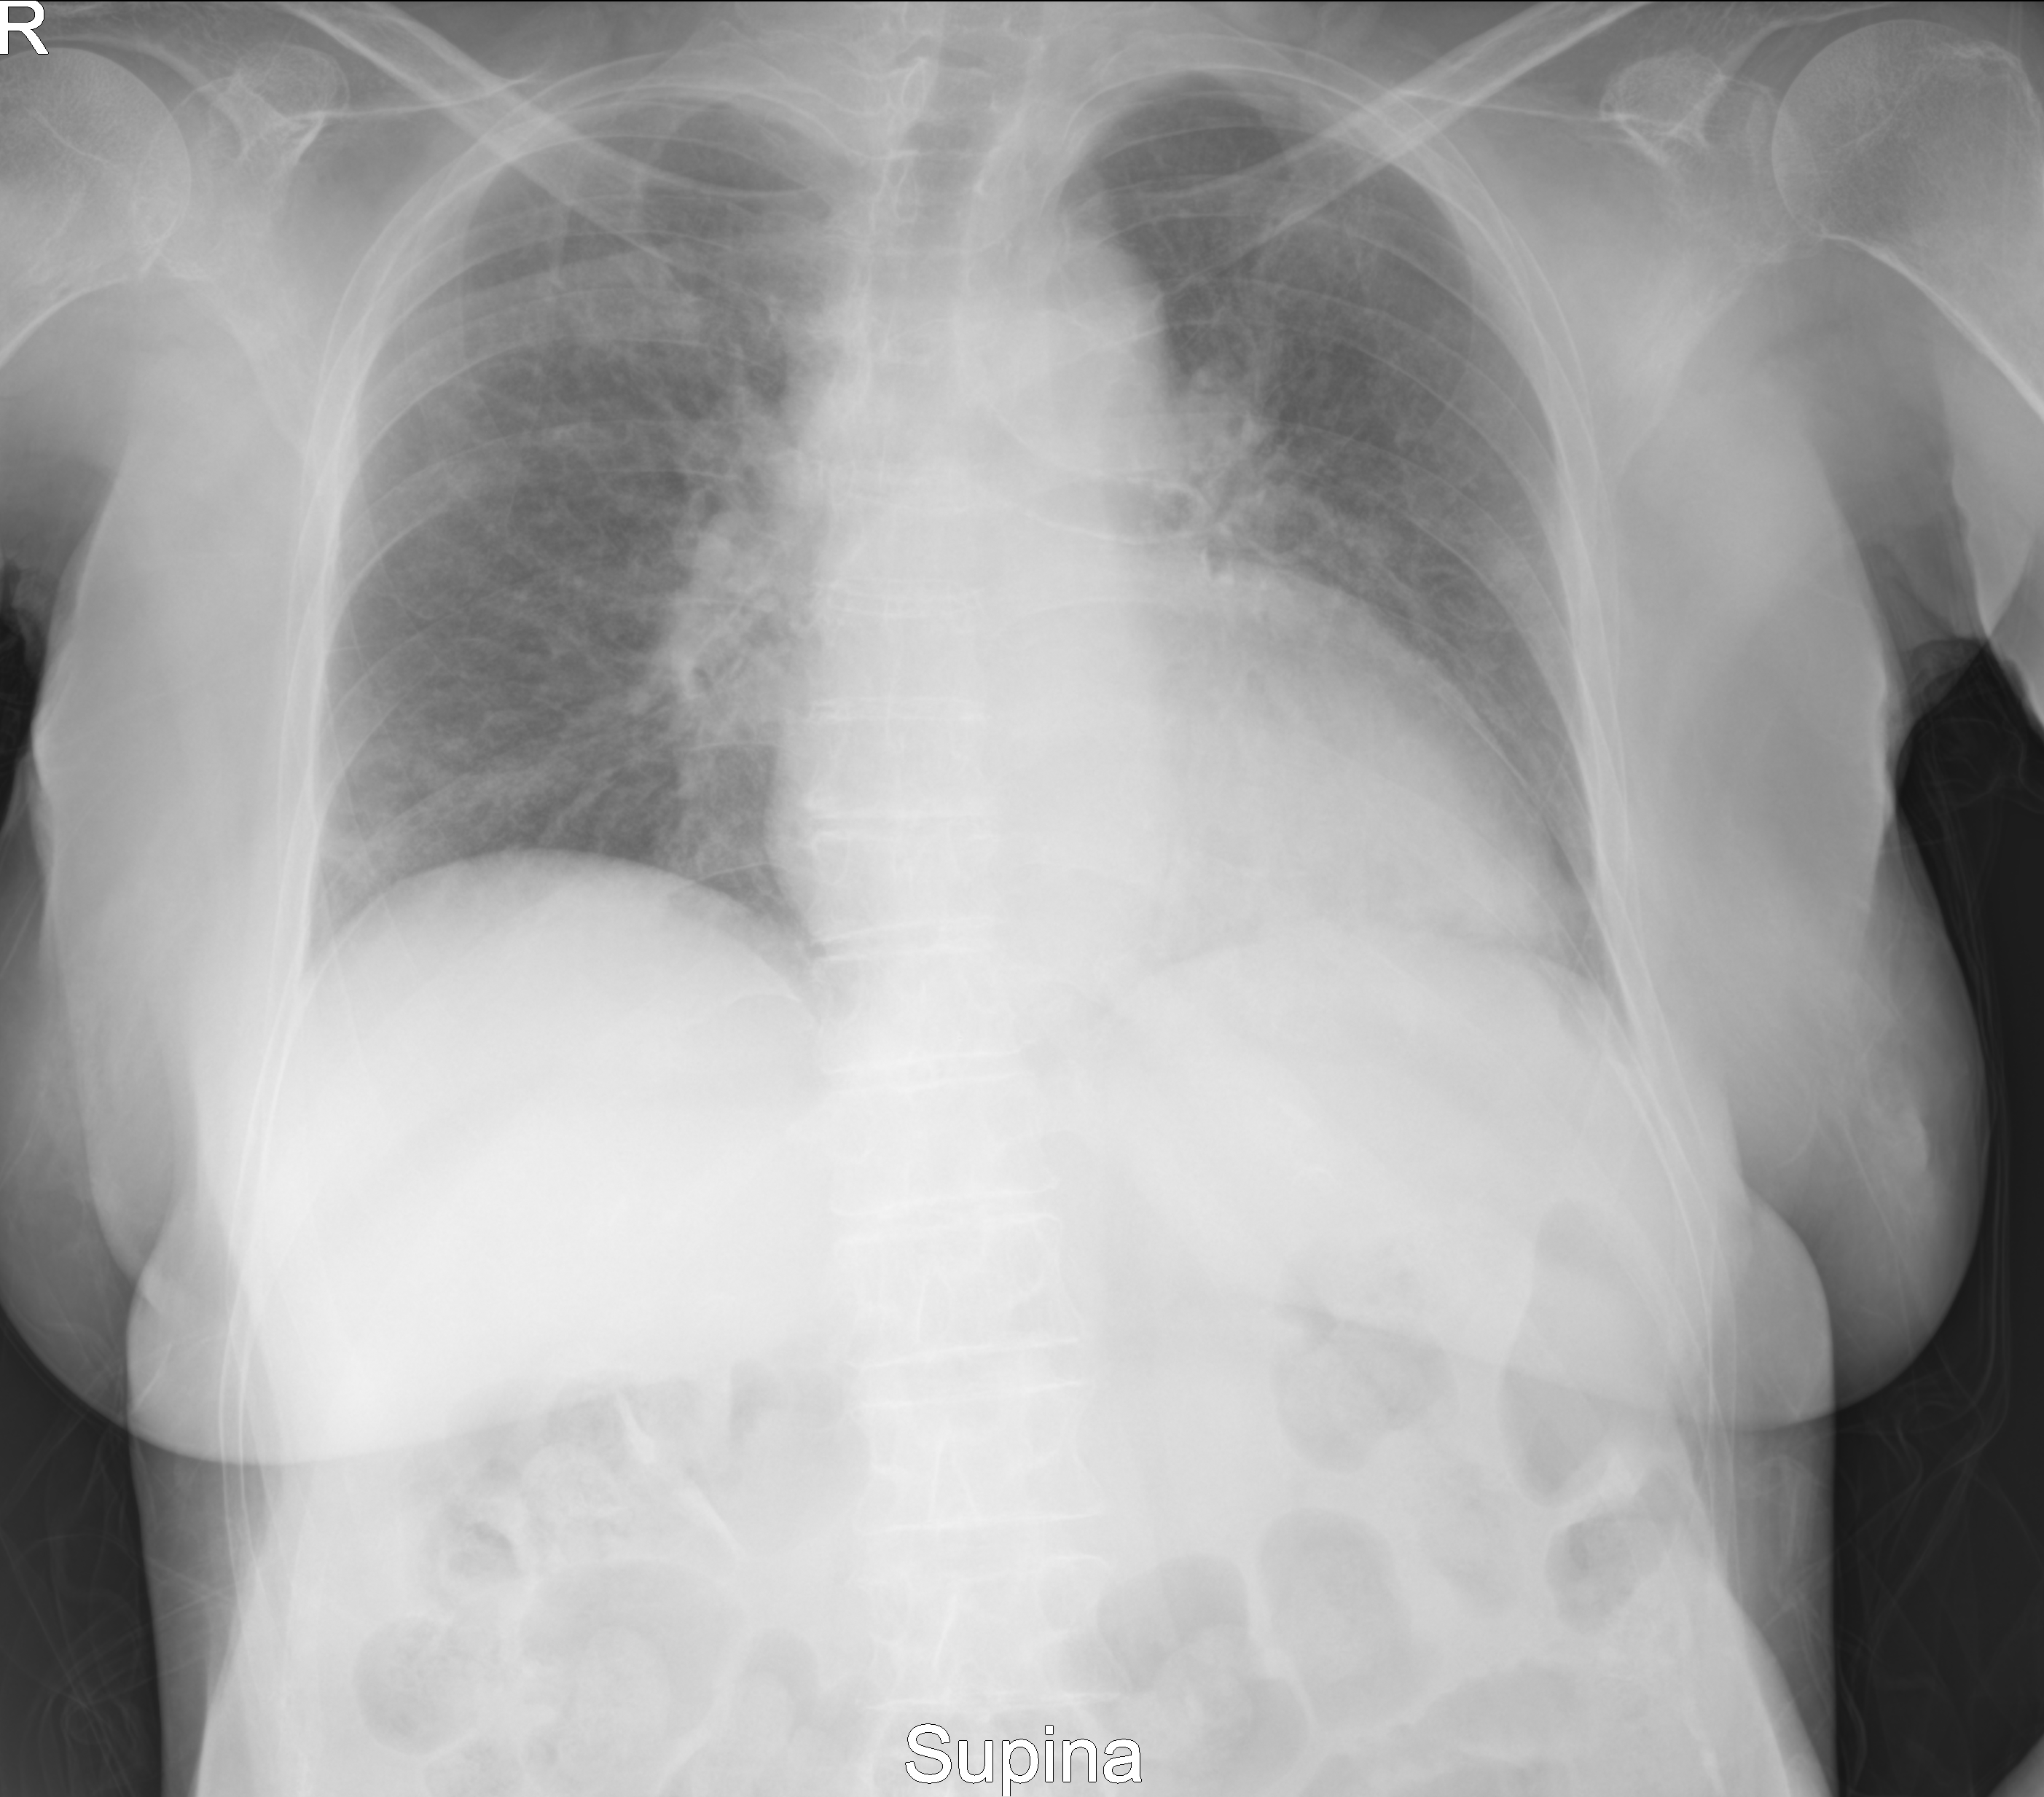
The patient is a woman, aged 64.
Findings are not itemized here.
Examination: chest radiograph, single anteroposterior (AP) view.
The patient tested negative for COVID-19 on a nasopharyngeal swab.